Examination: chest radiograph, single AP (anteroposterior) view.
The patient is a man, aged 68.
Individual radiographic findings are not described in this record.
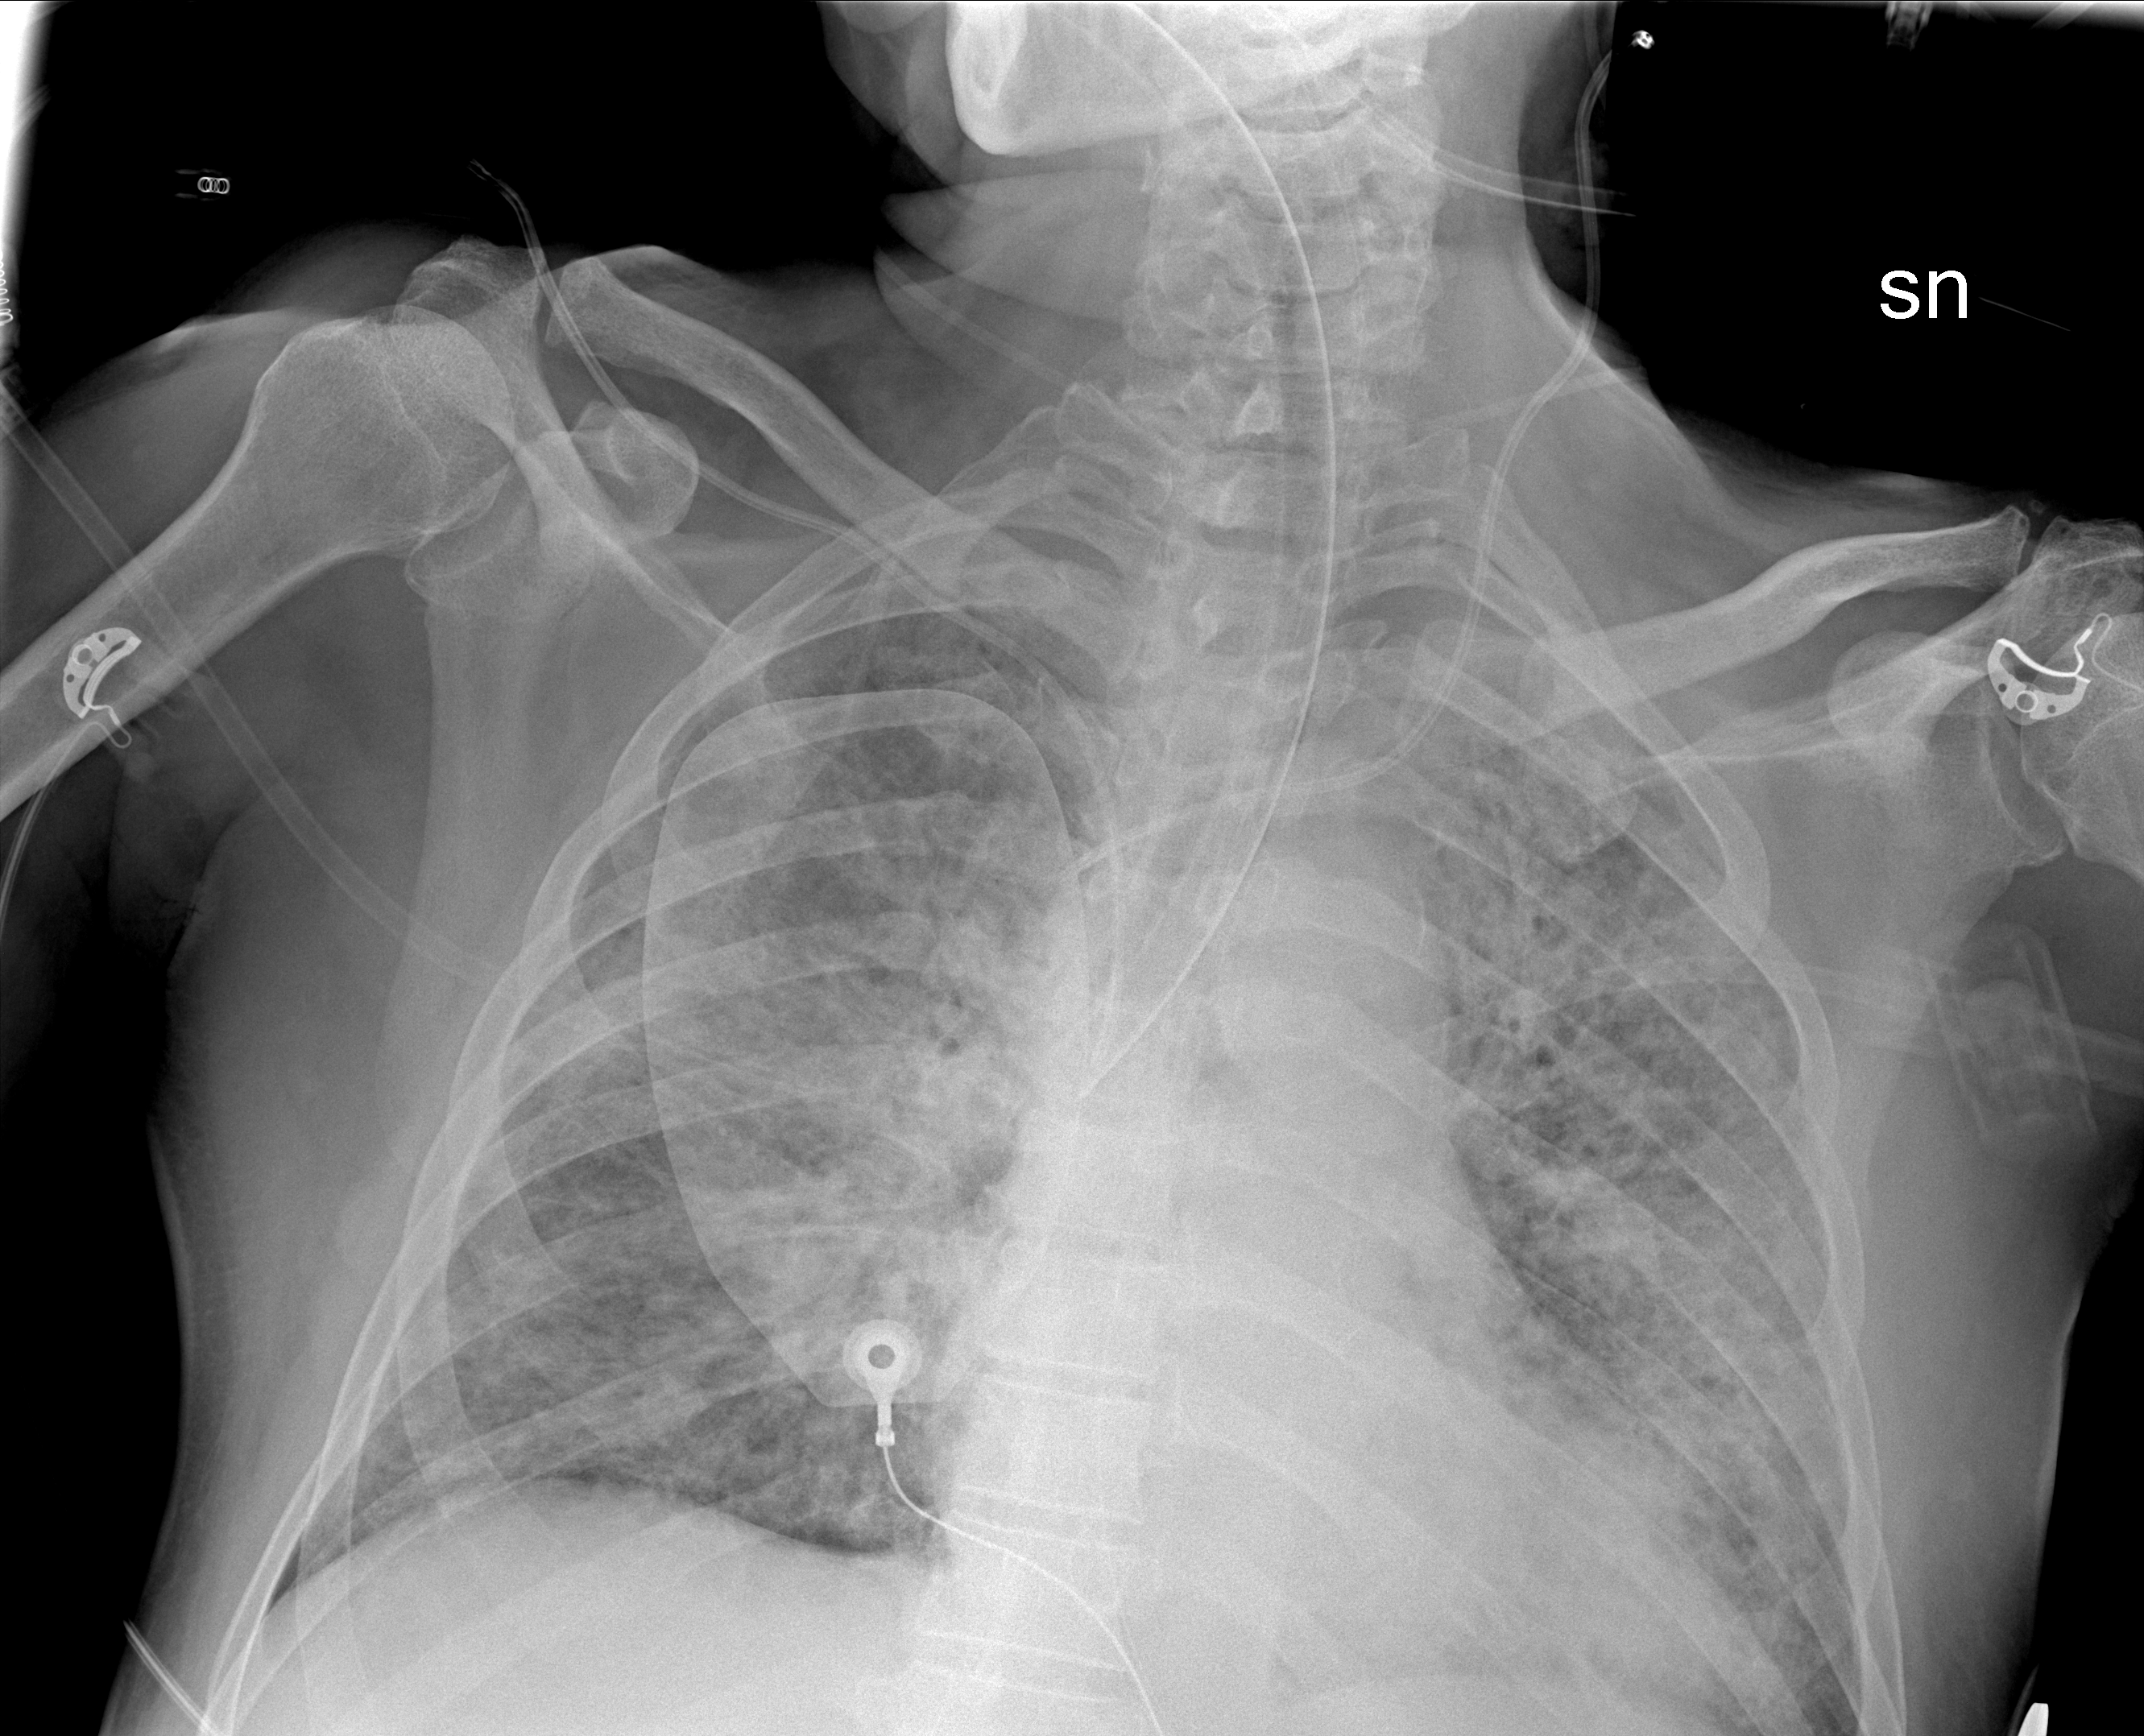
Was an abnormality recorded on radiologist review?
Yes. On radiologist review, at least one radiological finding was present.
The patient's COVID-19 swab test came back positive.